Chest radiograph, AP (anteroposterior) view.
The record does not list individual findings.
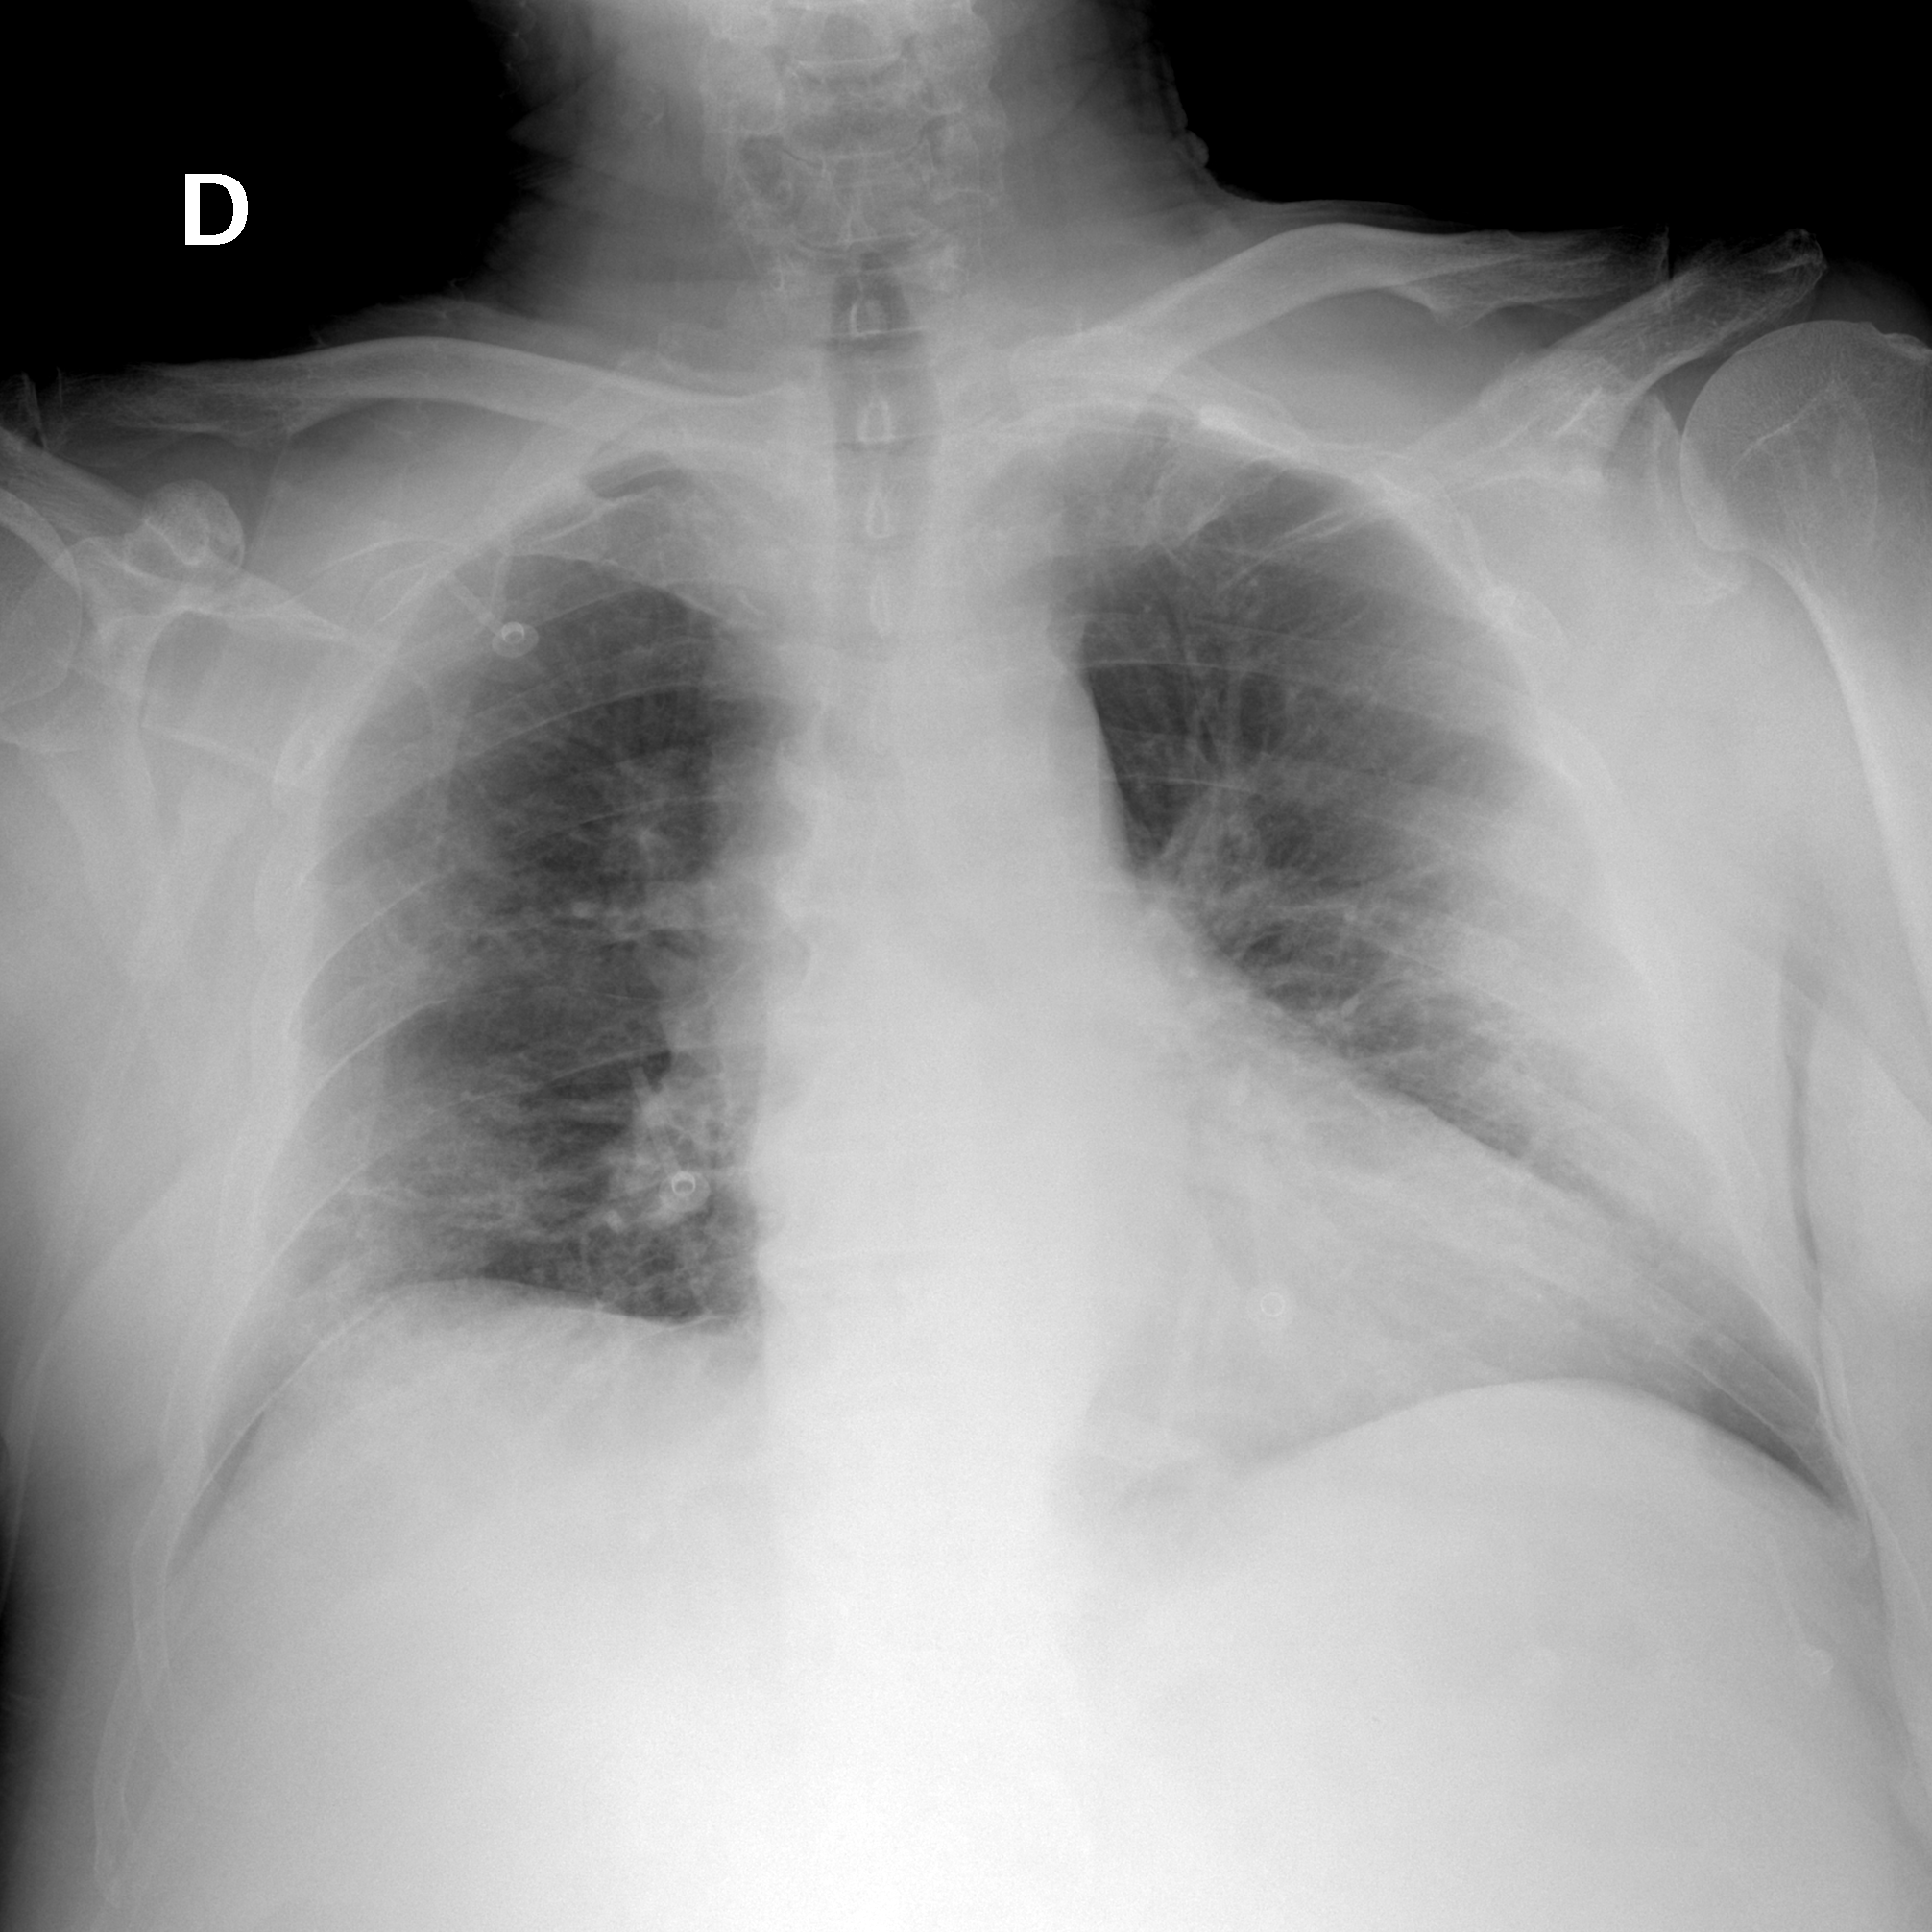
The patient's COVID-19 swab test came back positive.